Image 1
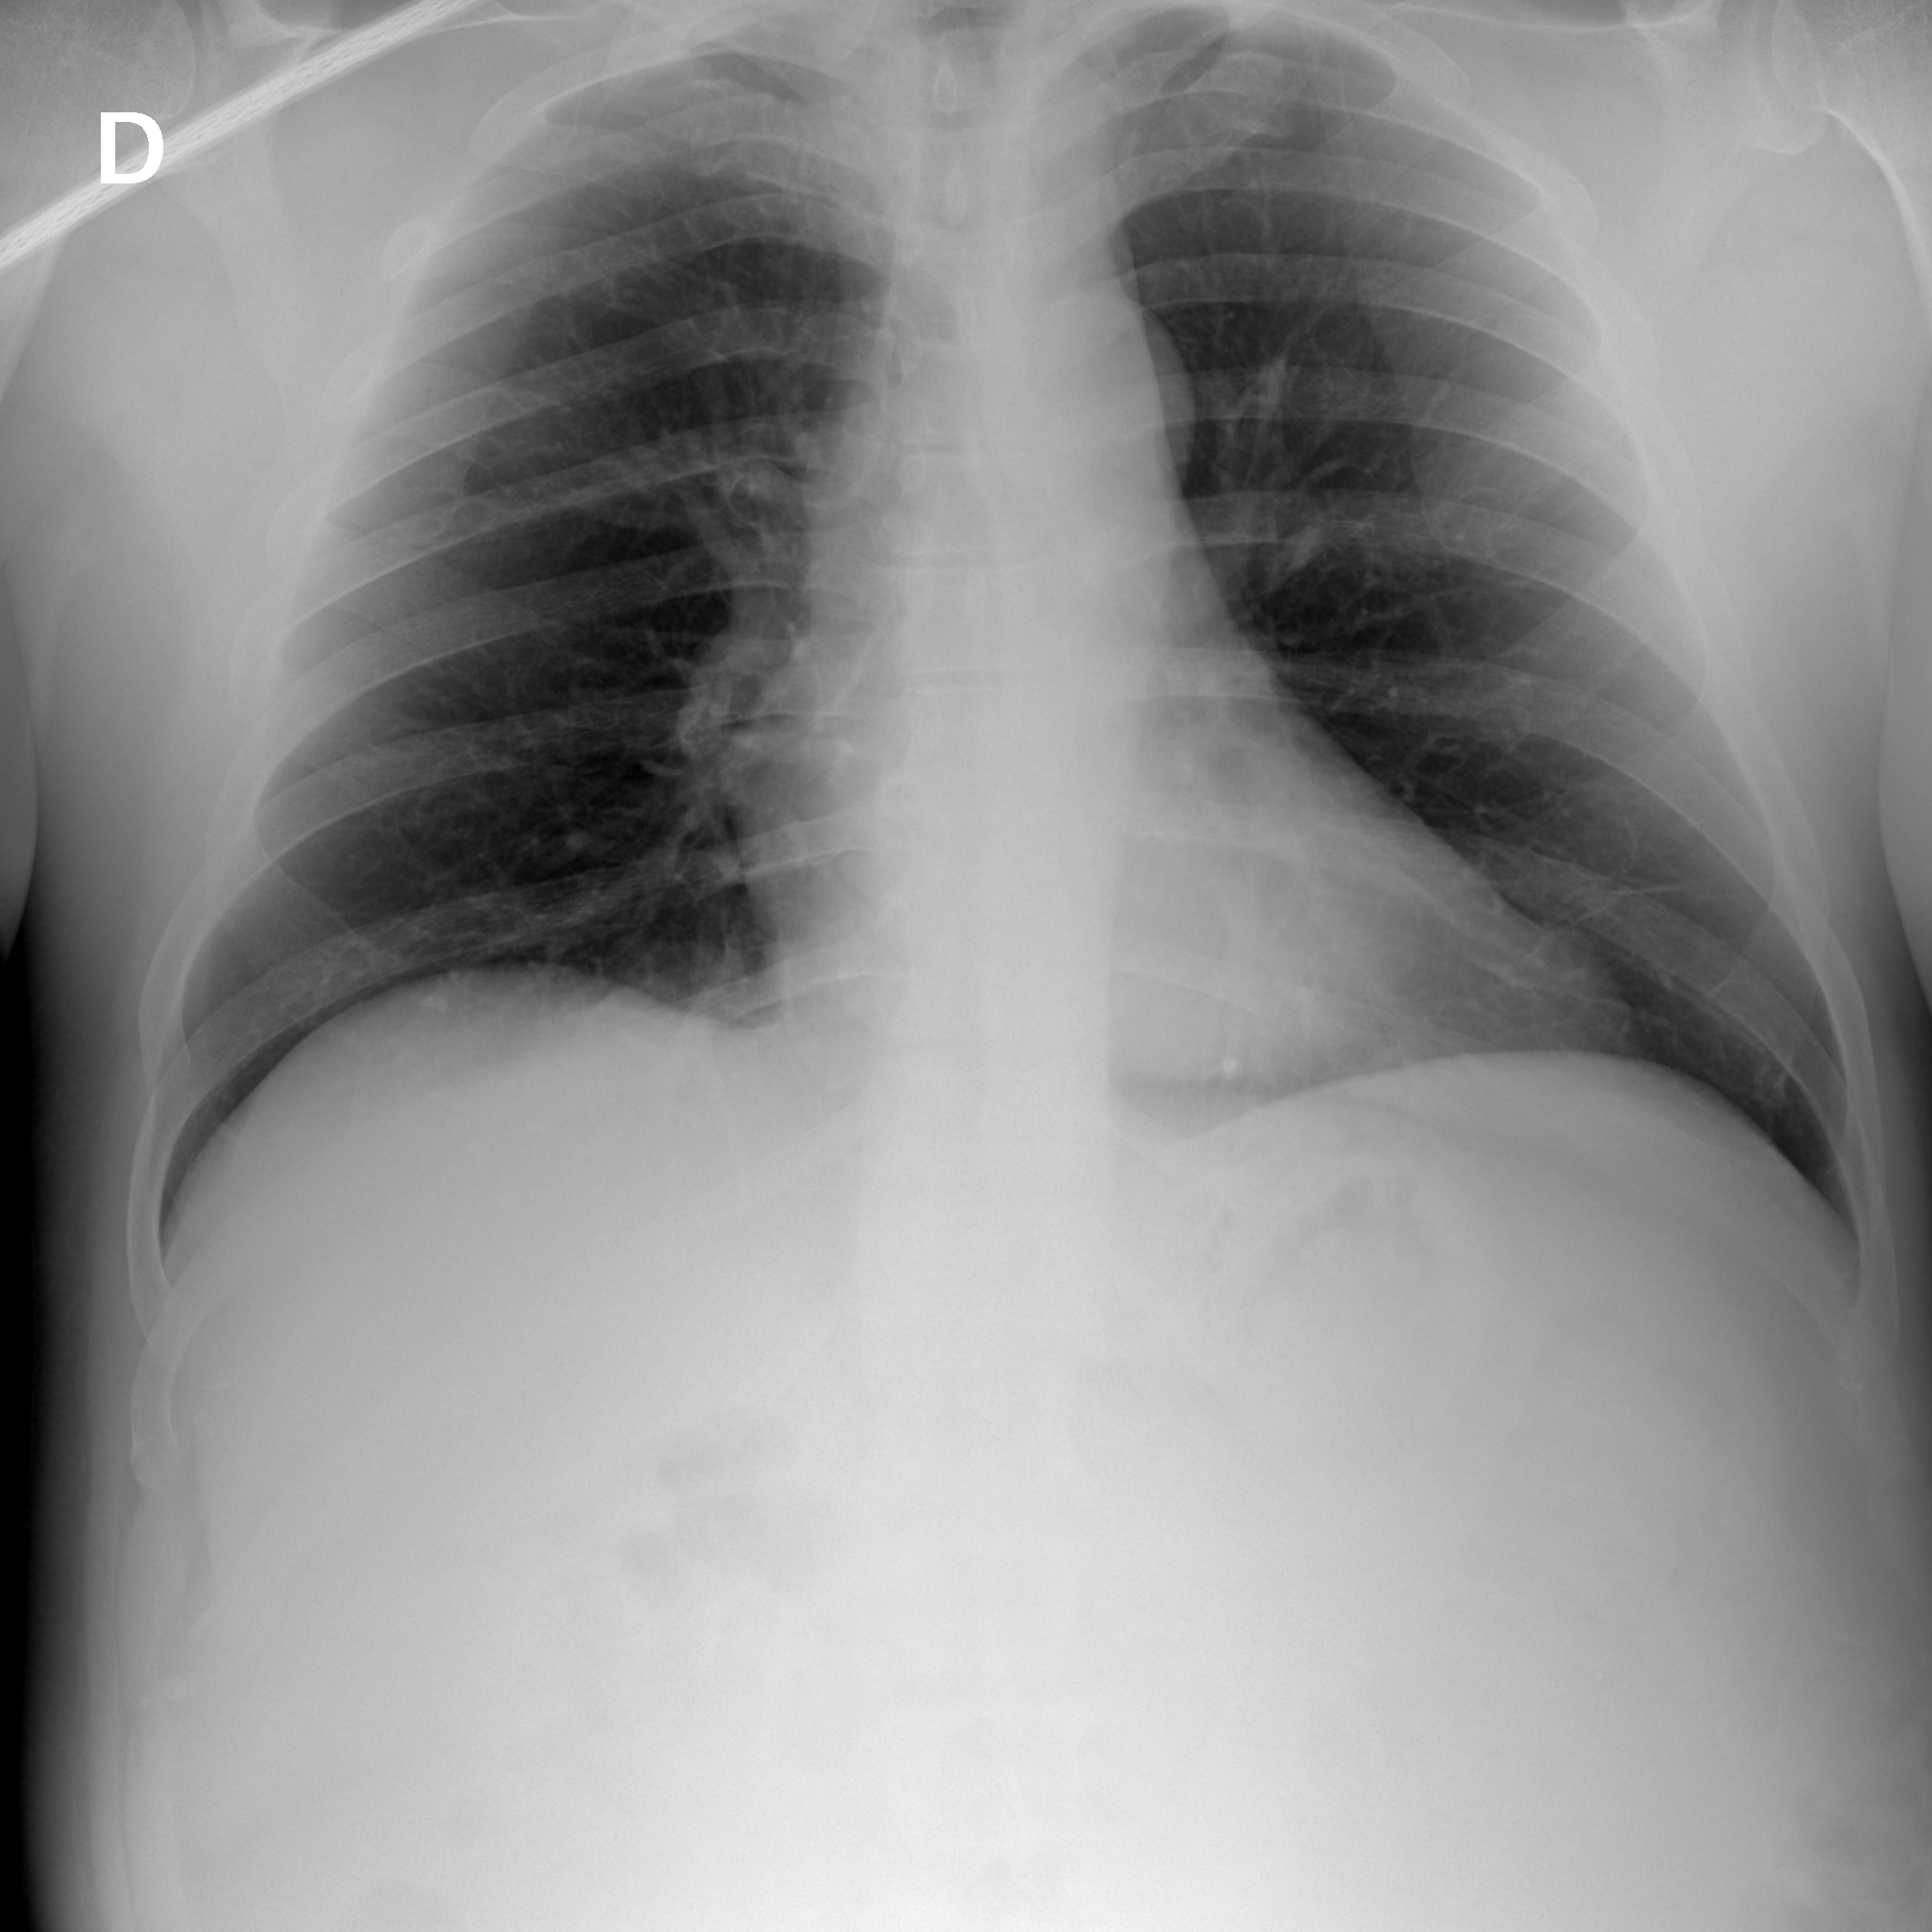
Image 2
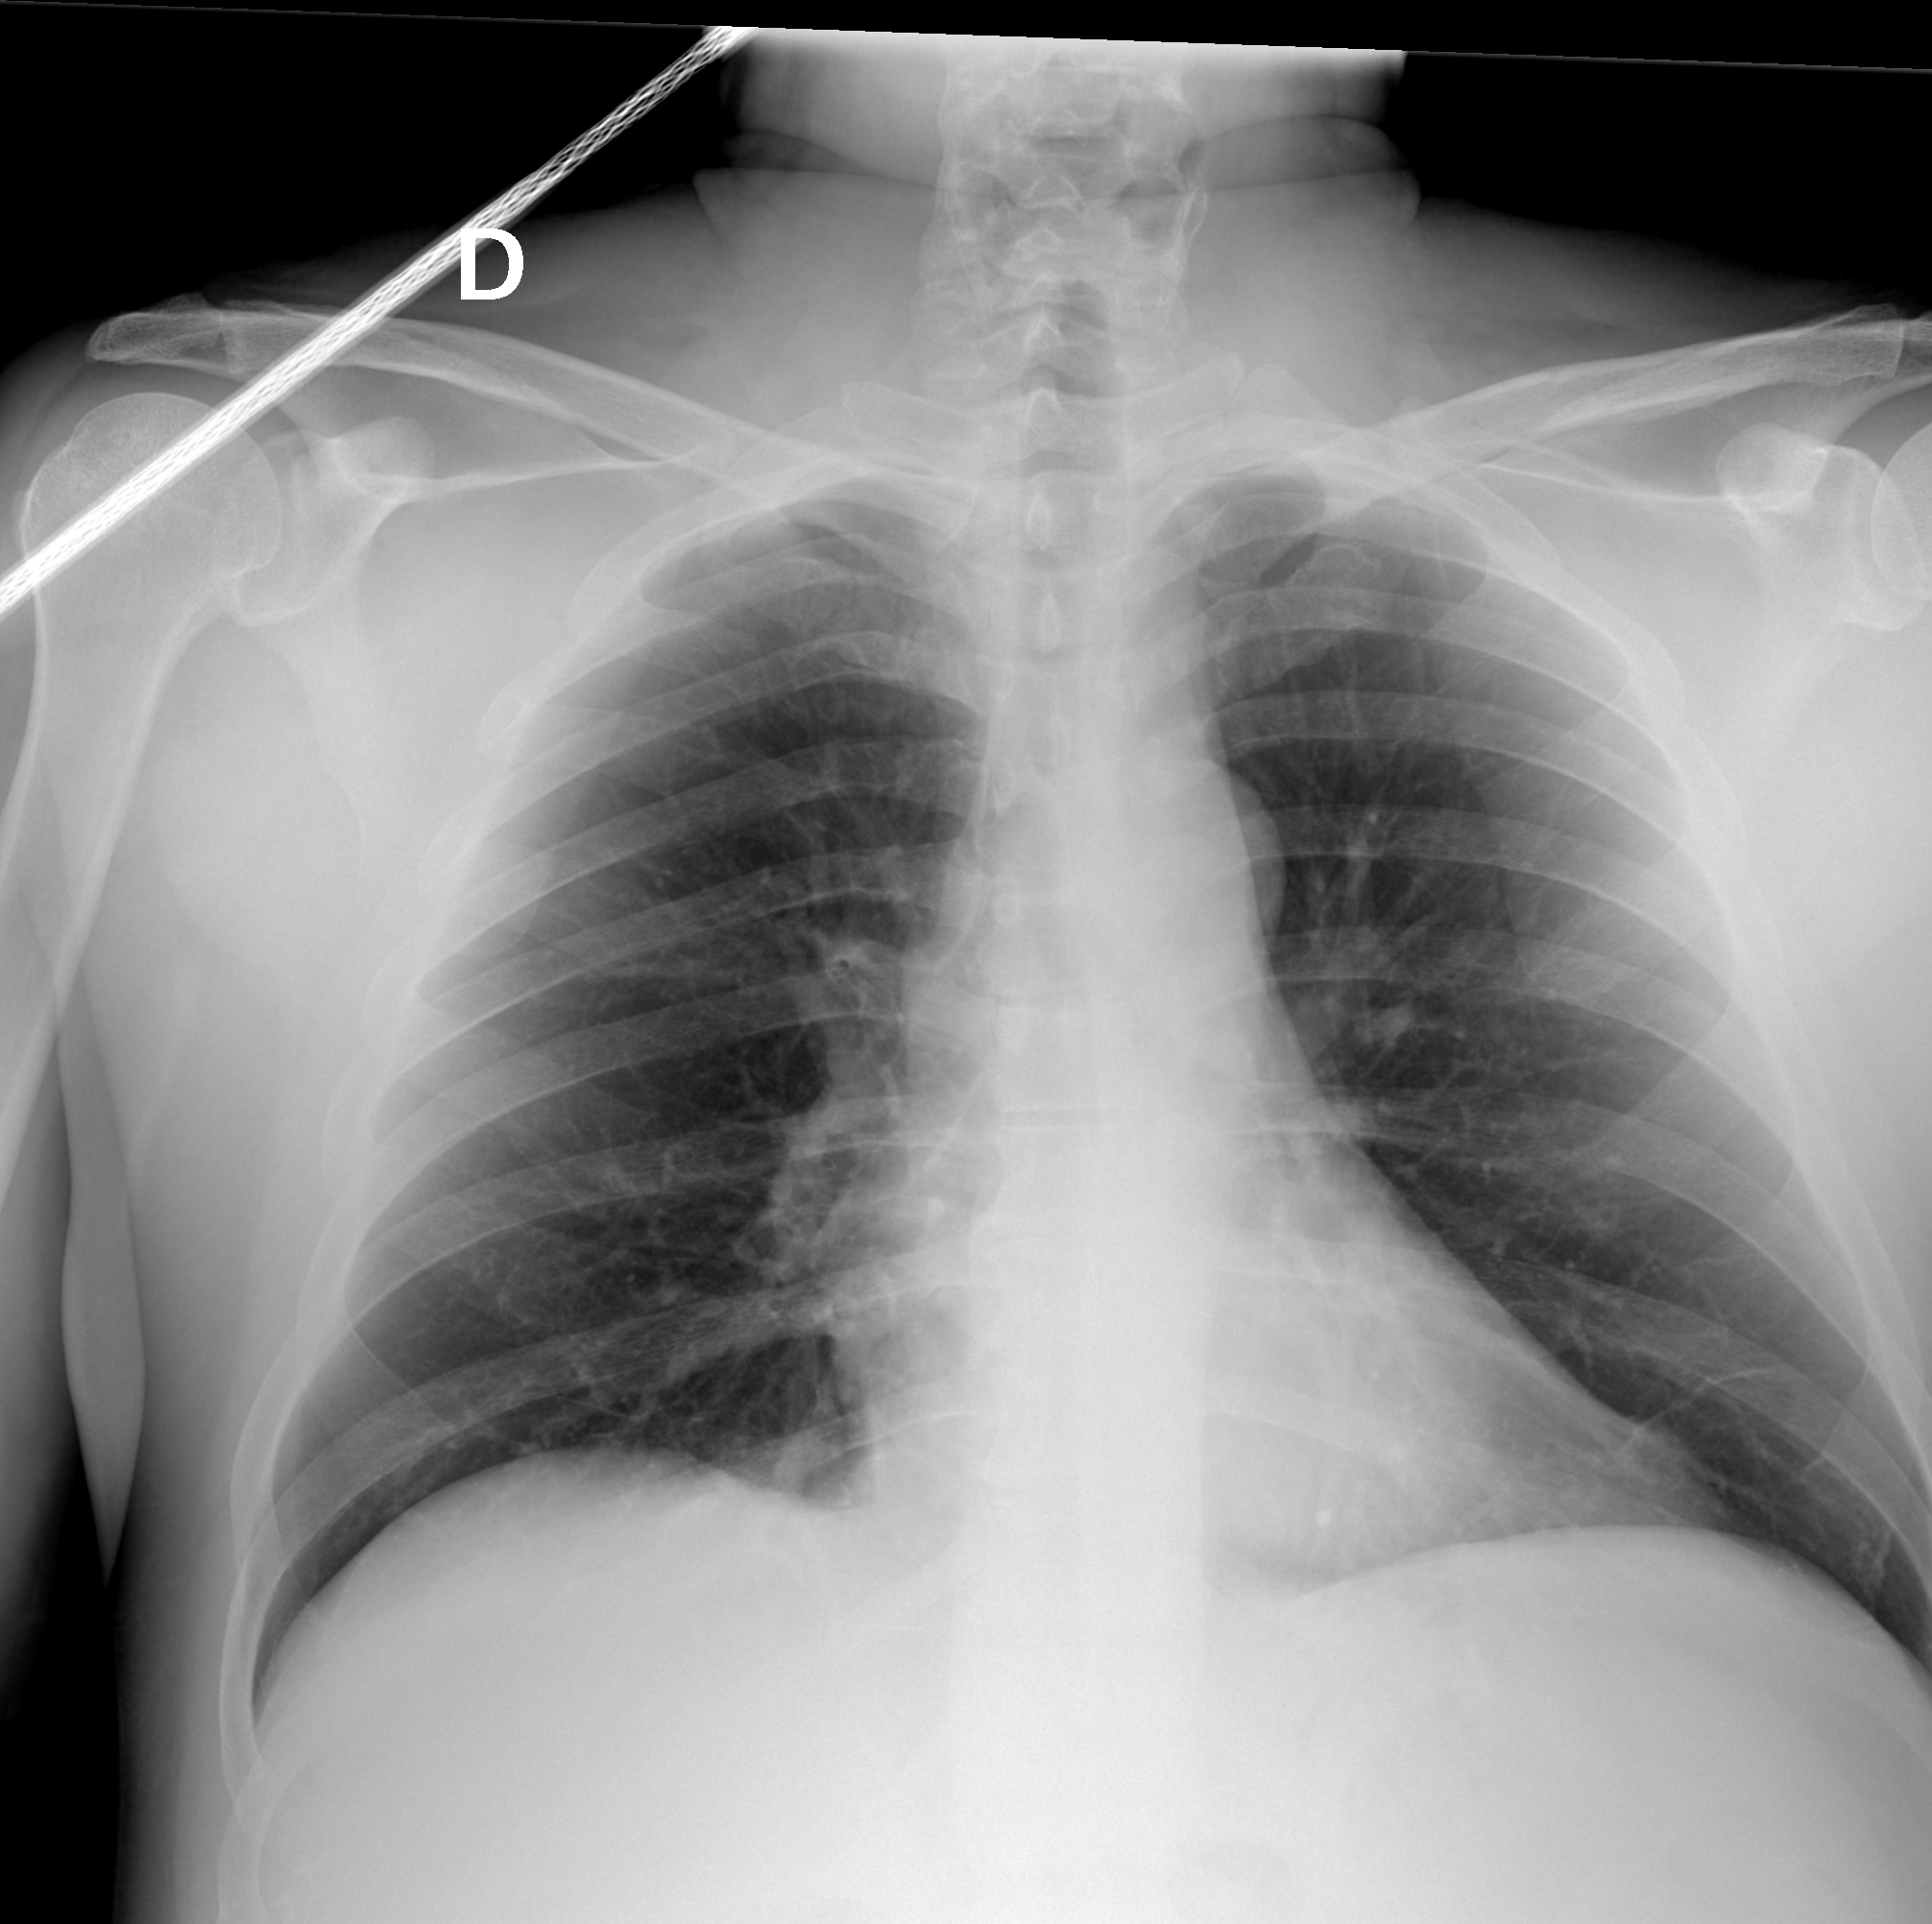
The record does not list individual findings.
Chest radiographs from one examination: AP (Image 1).
Laboratory testing of a nasopharyngeal swab was positive for SARS-CoV-2.